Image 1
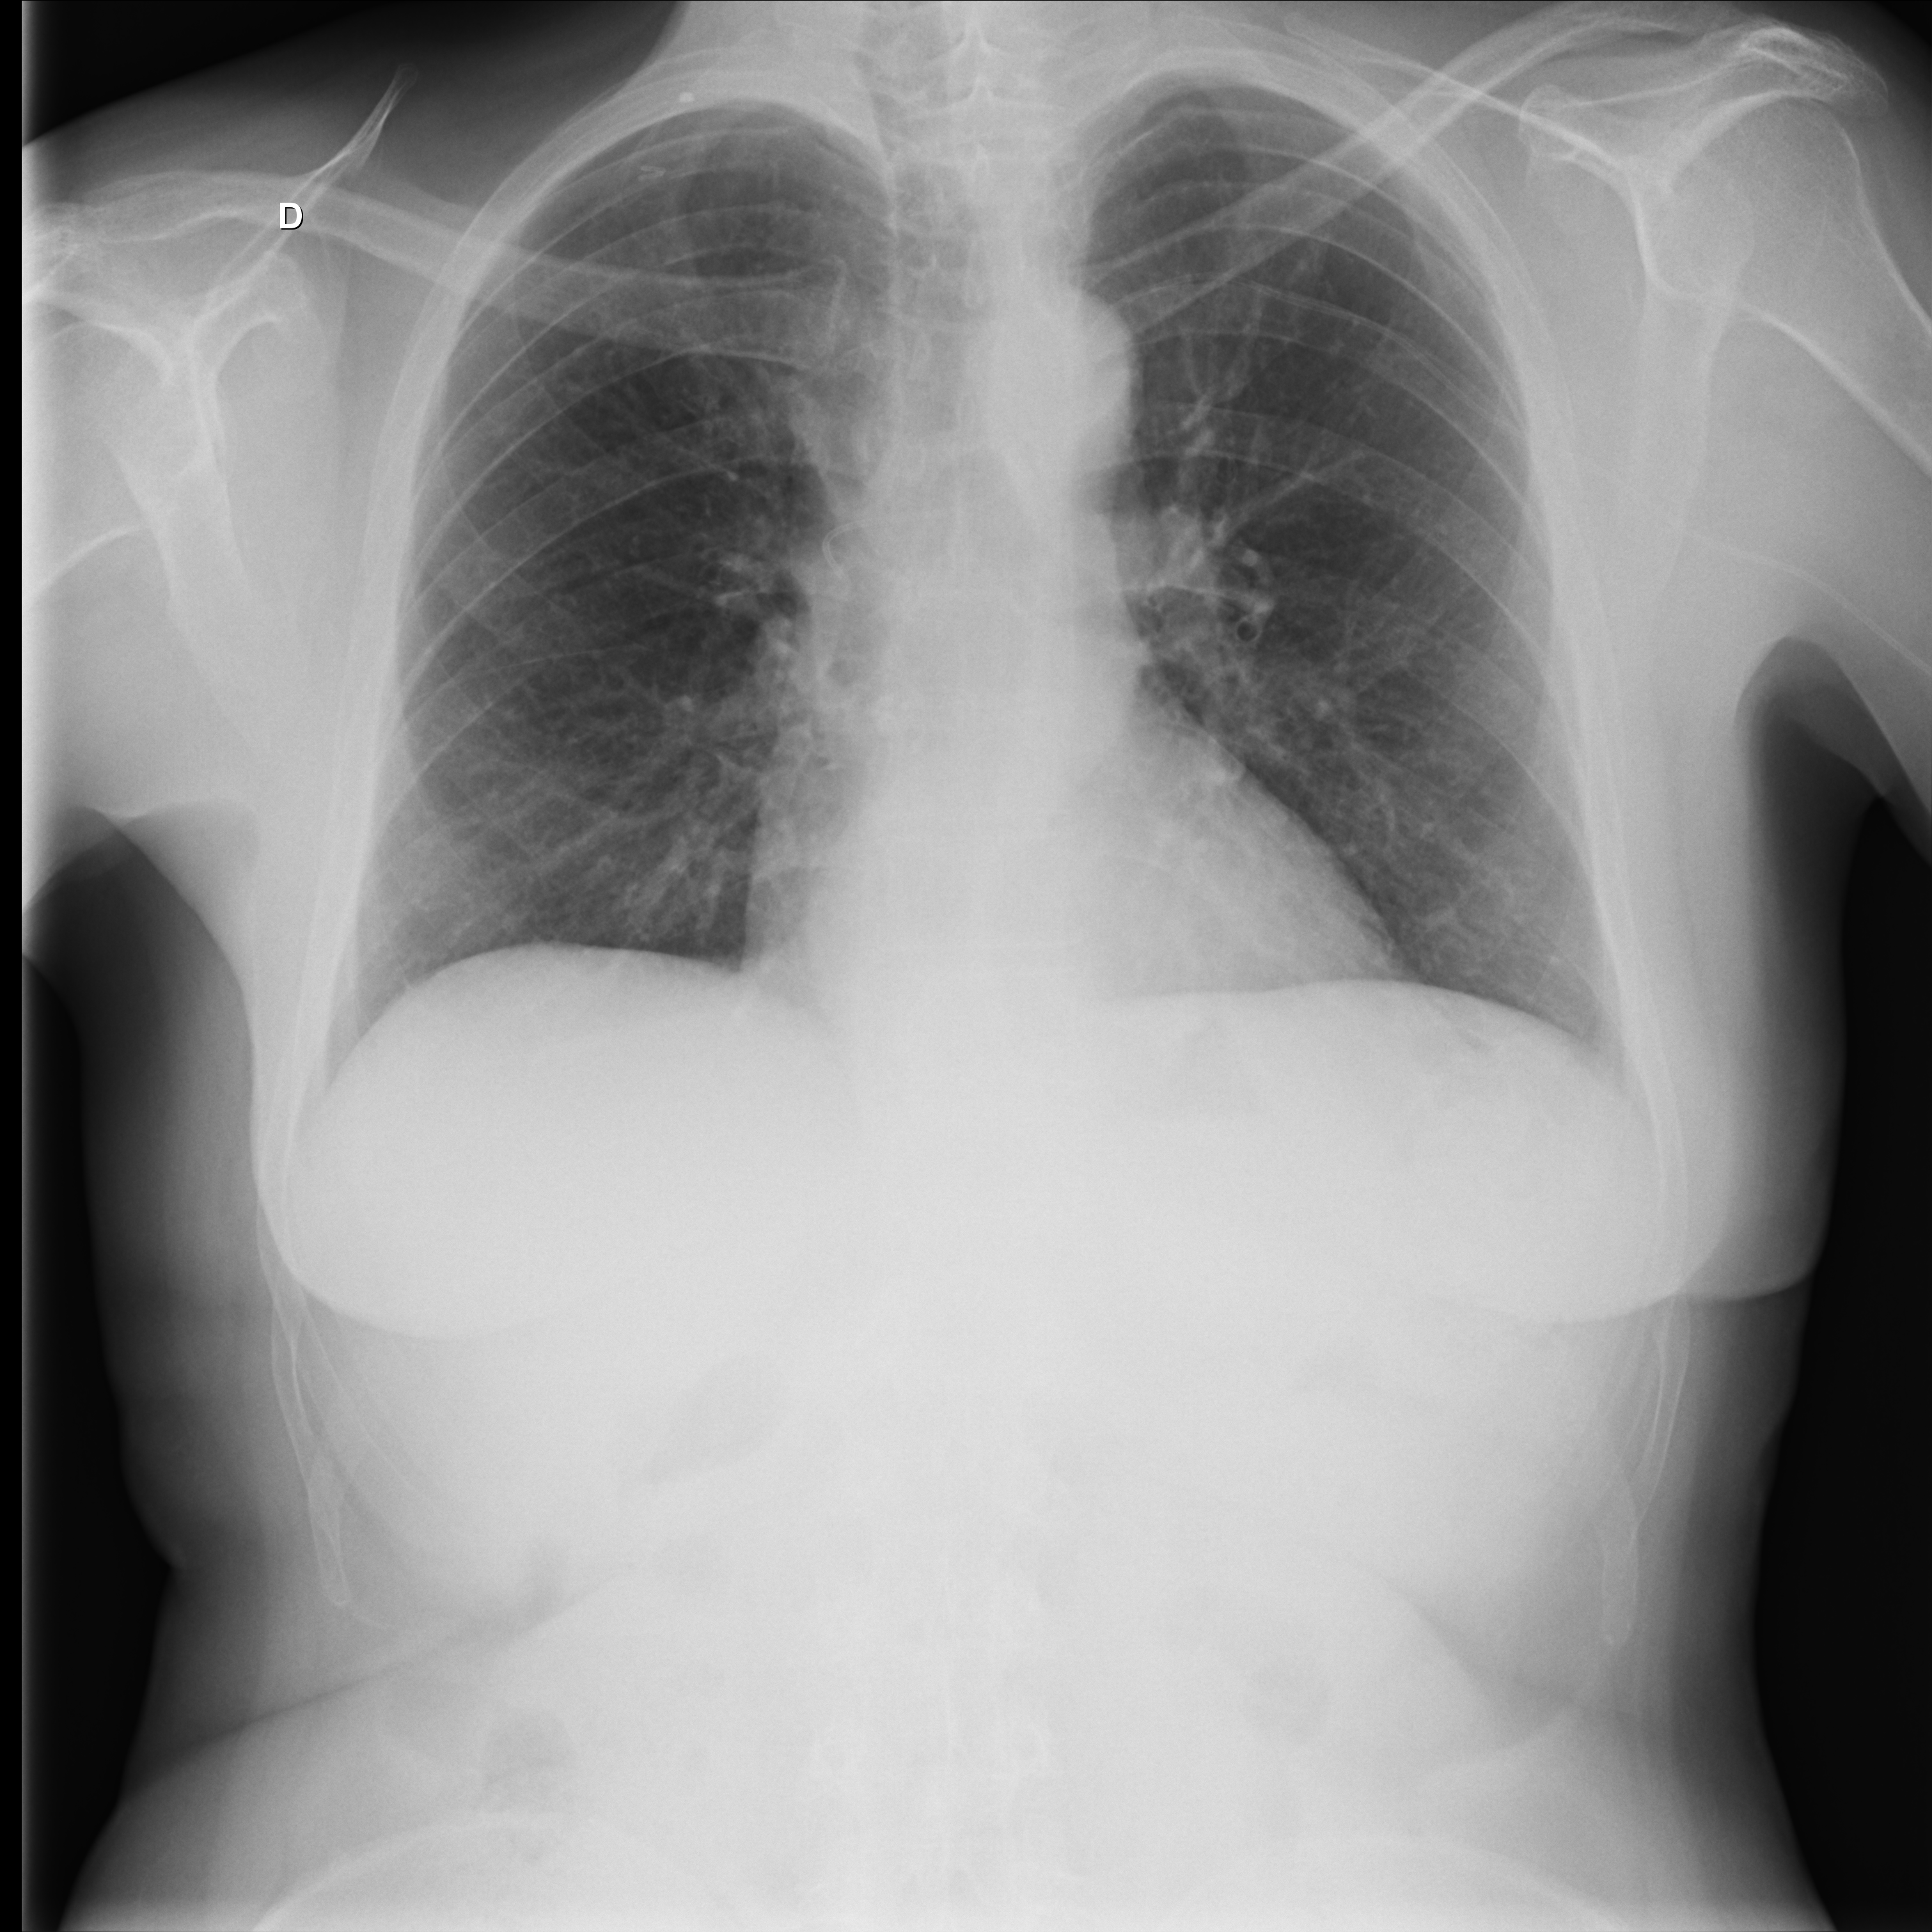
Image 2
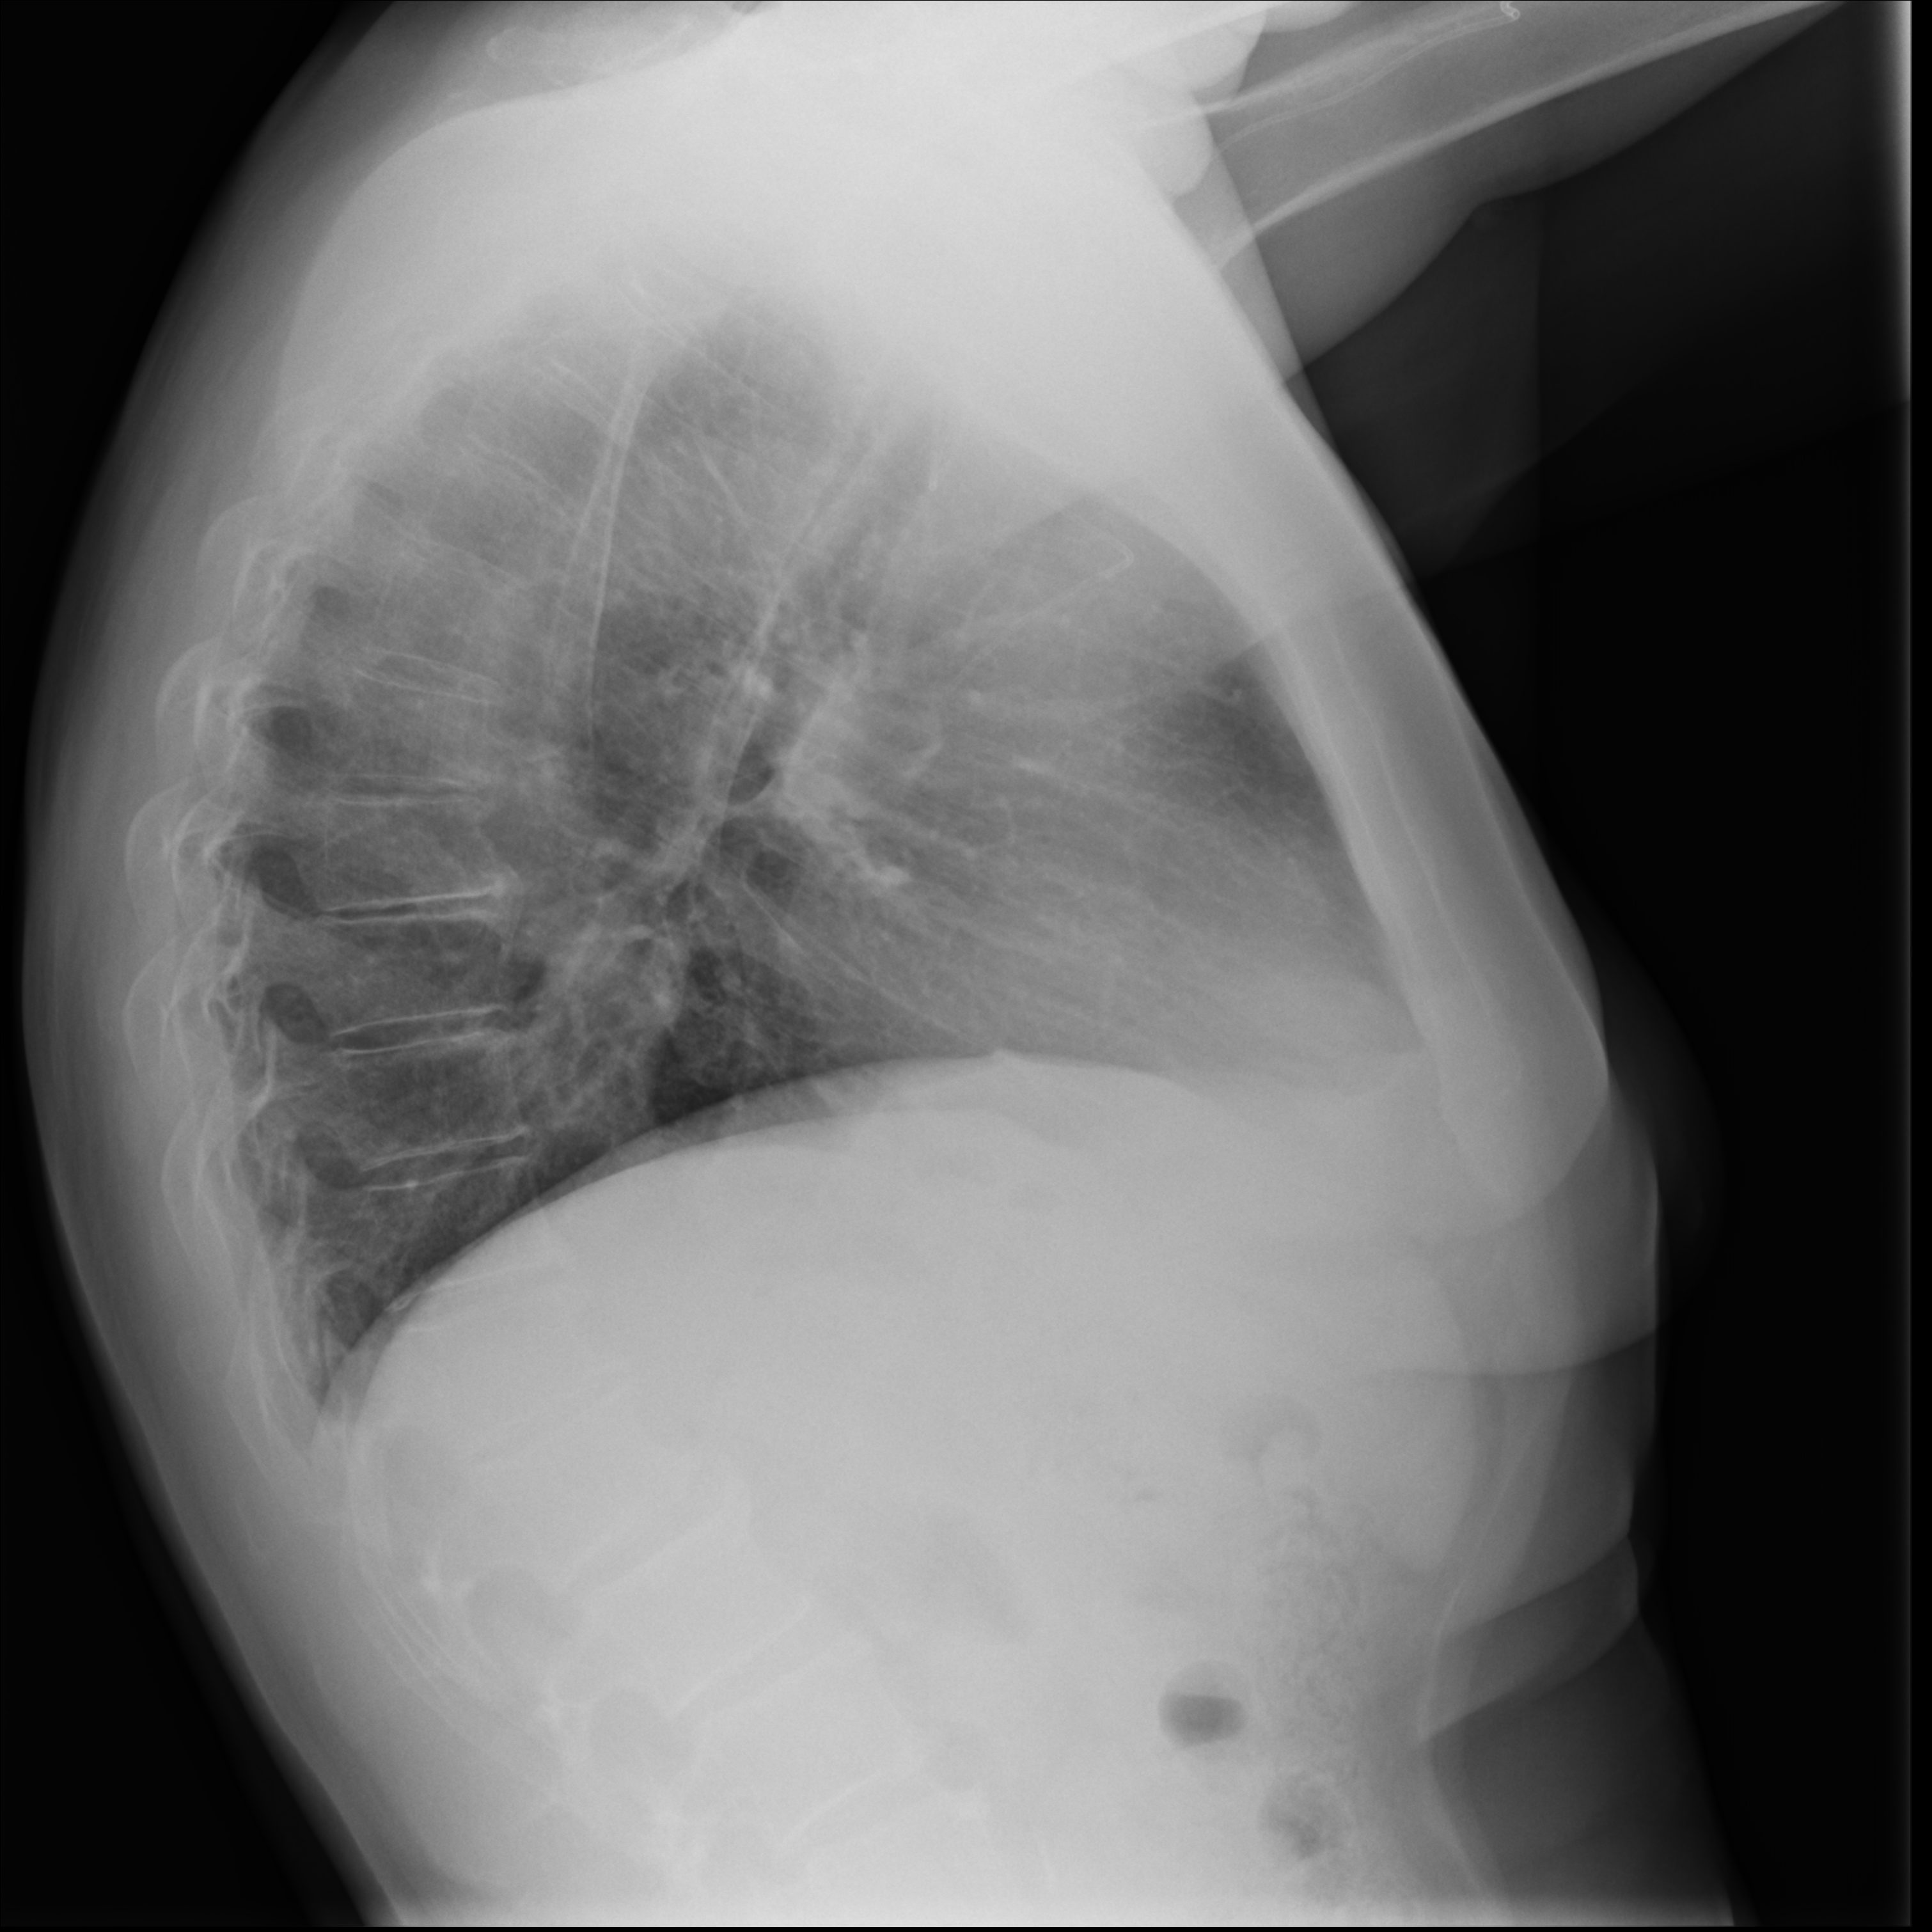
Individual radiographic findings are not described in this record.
Chest radiographs from one examination: PA (Image 1), lateral (Image 2).
SARS-CoV-2 swab:
Negative (virus not detected).
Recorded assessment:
Abnormal finding present.